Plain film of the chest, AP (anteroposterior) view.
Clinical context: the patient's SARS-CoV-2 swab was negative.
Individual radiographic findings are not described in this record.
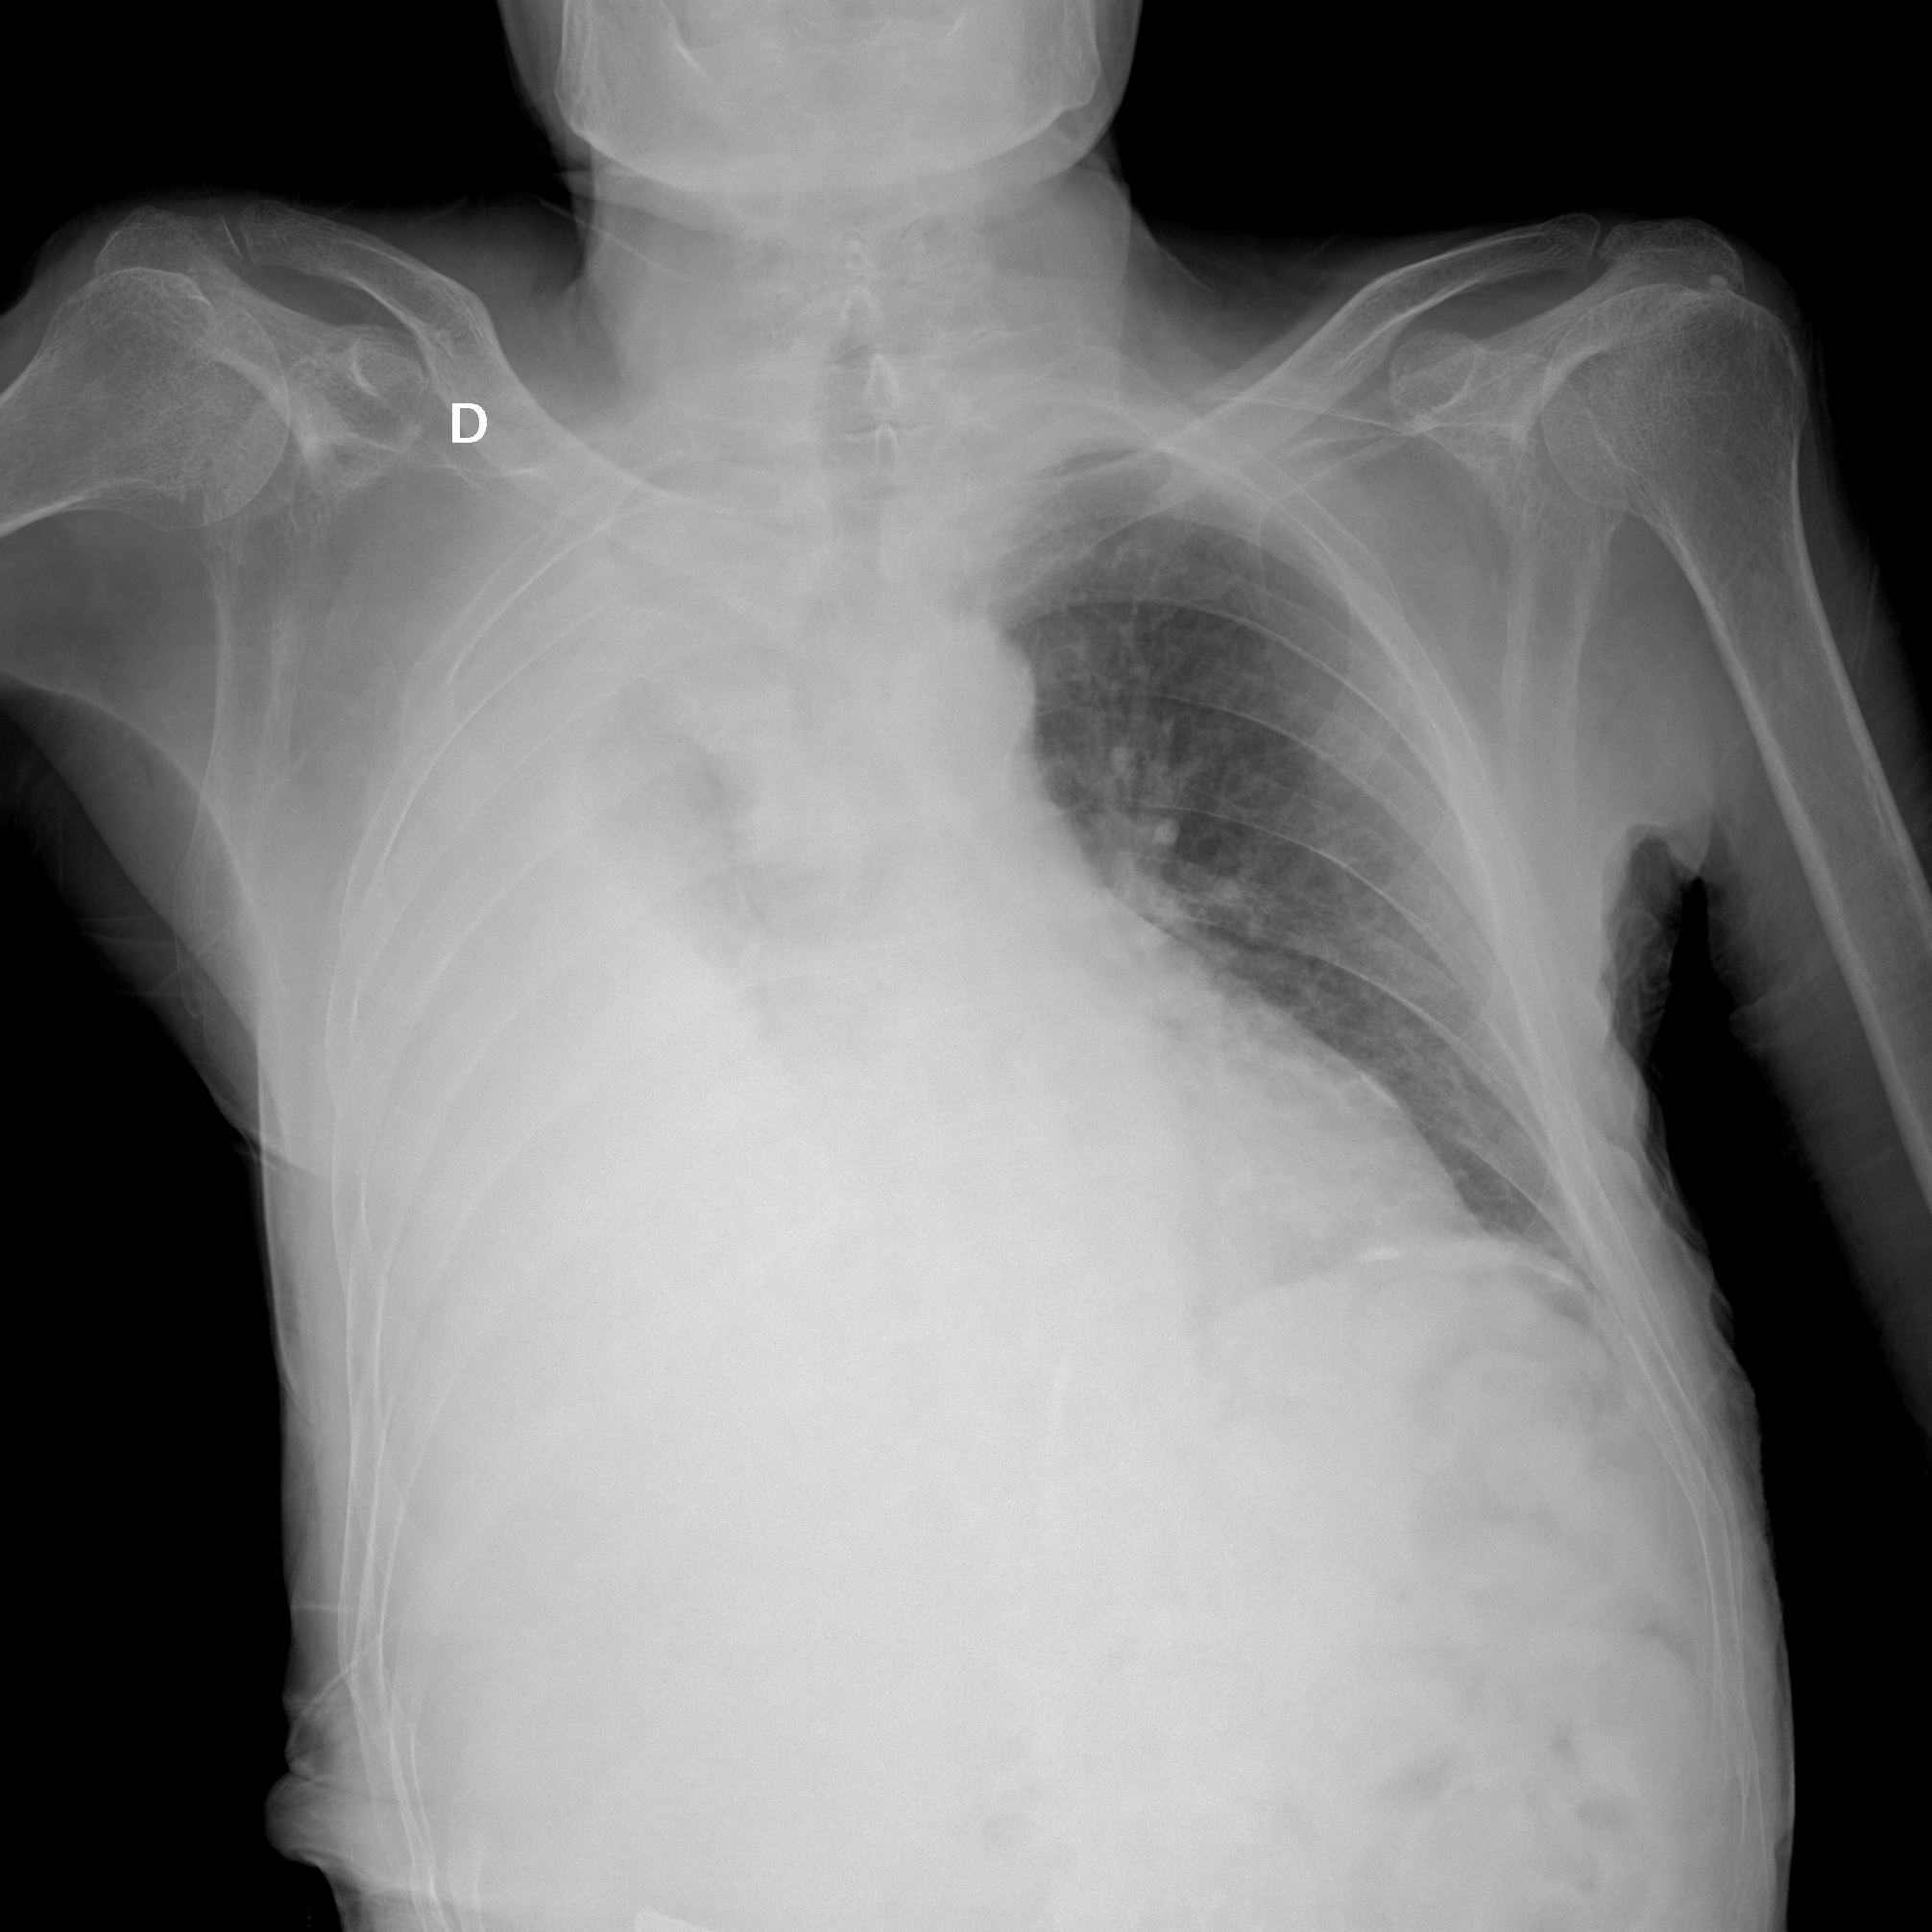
A radiological abnormality was recorded.